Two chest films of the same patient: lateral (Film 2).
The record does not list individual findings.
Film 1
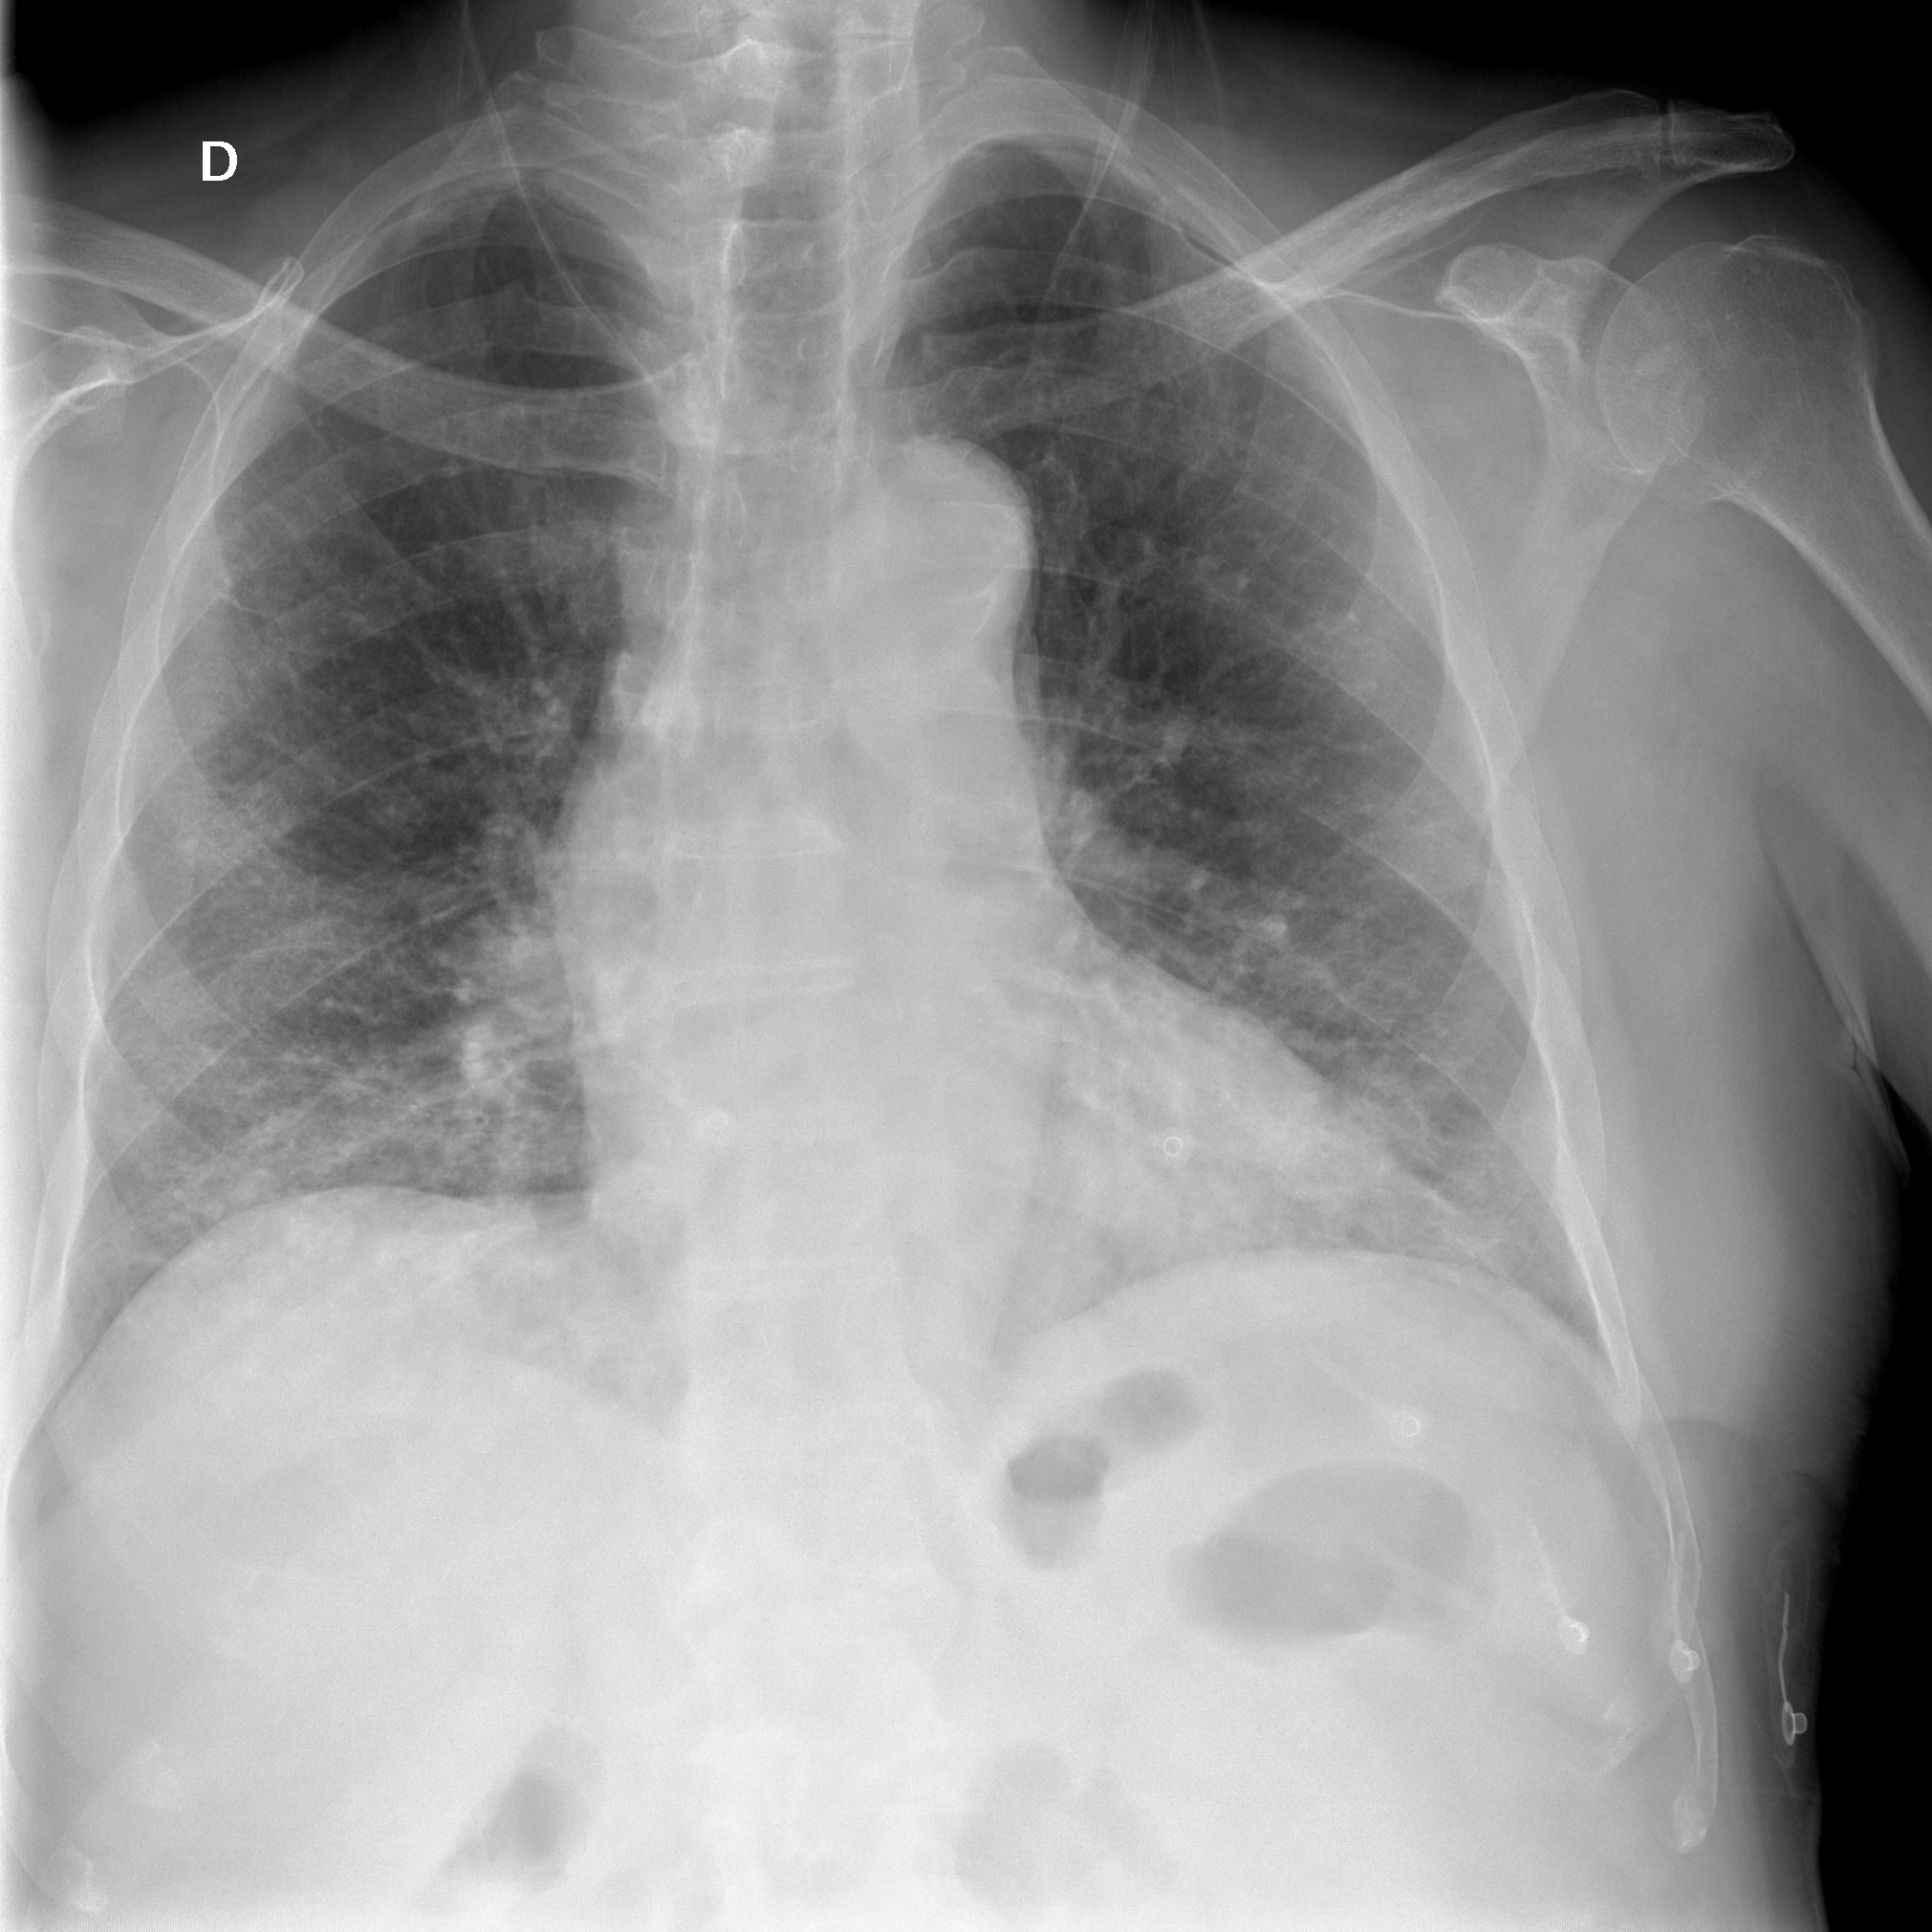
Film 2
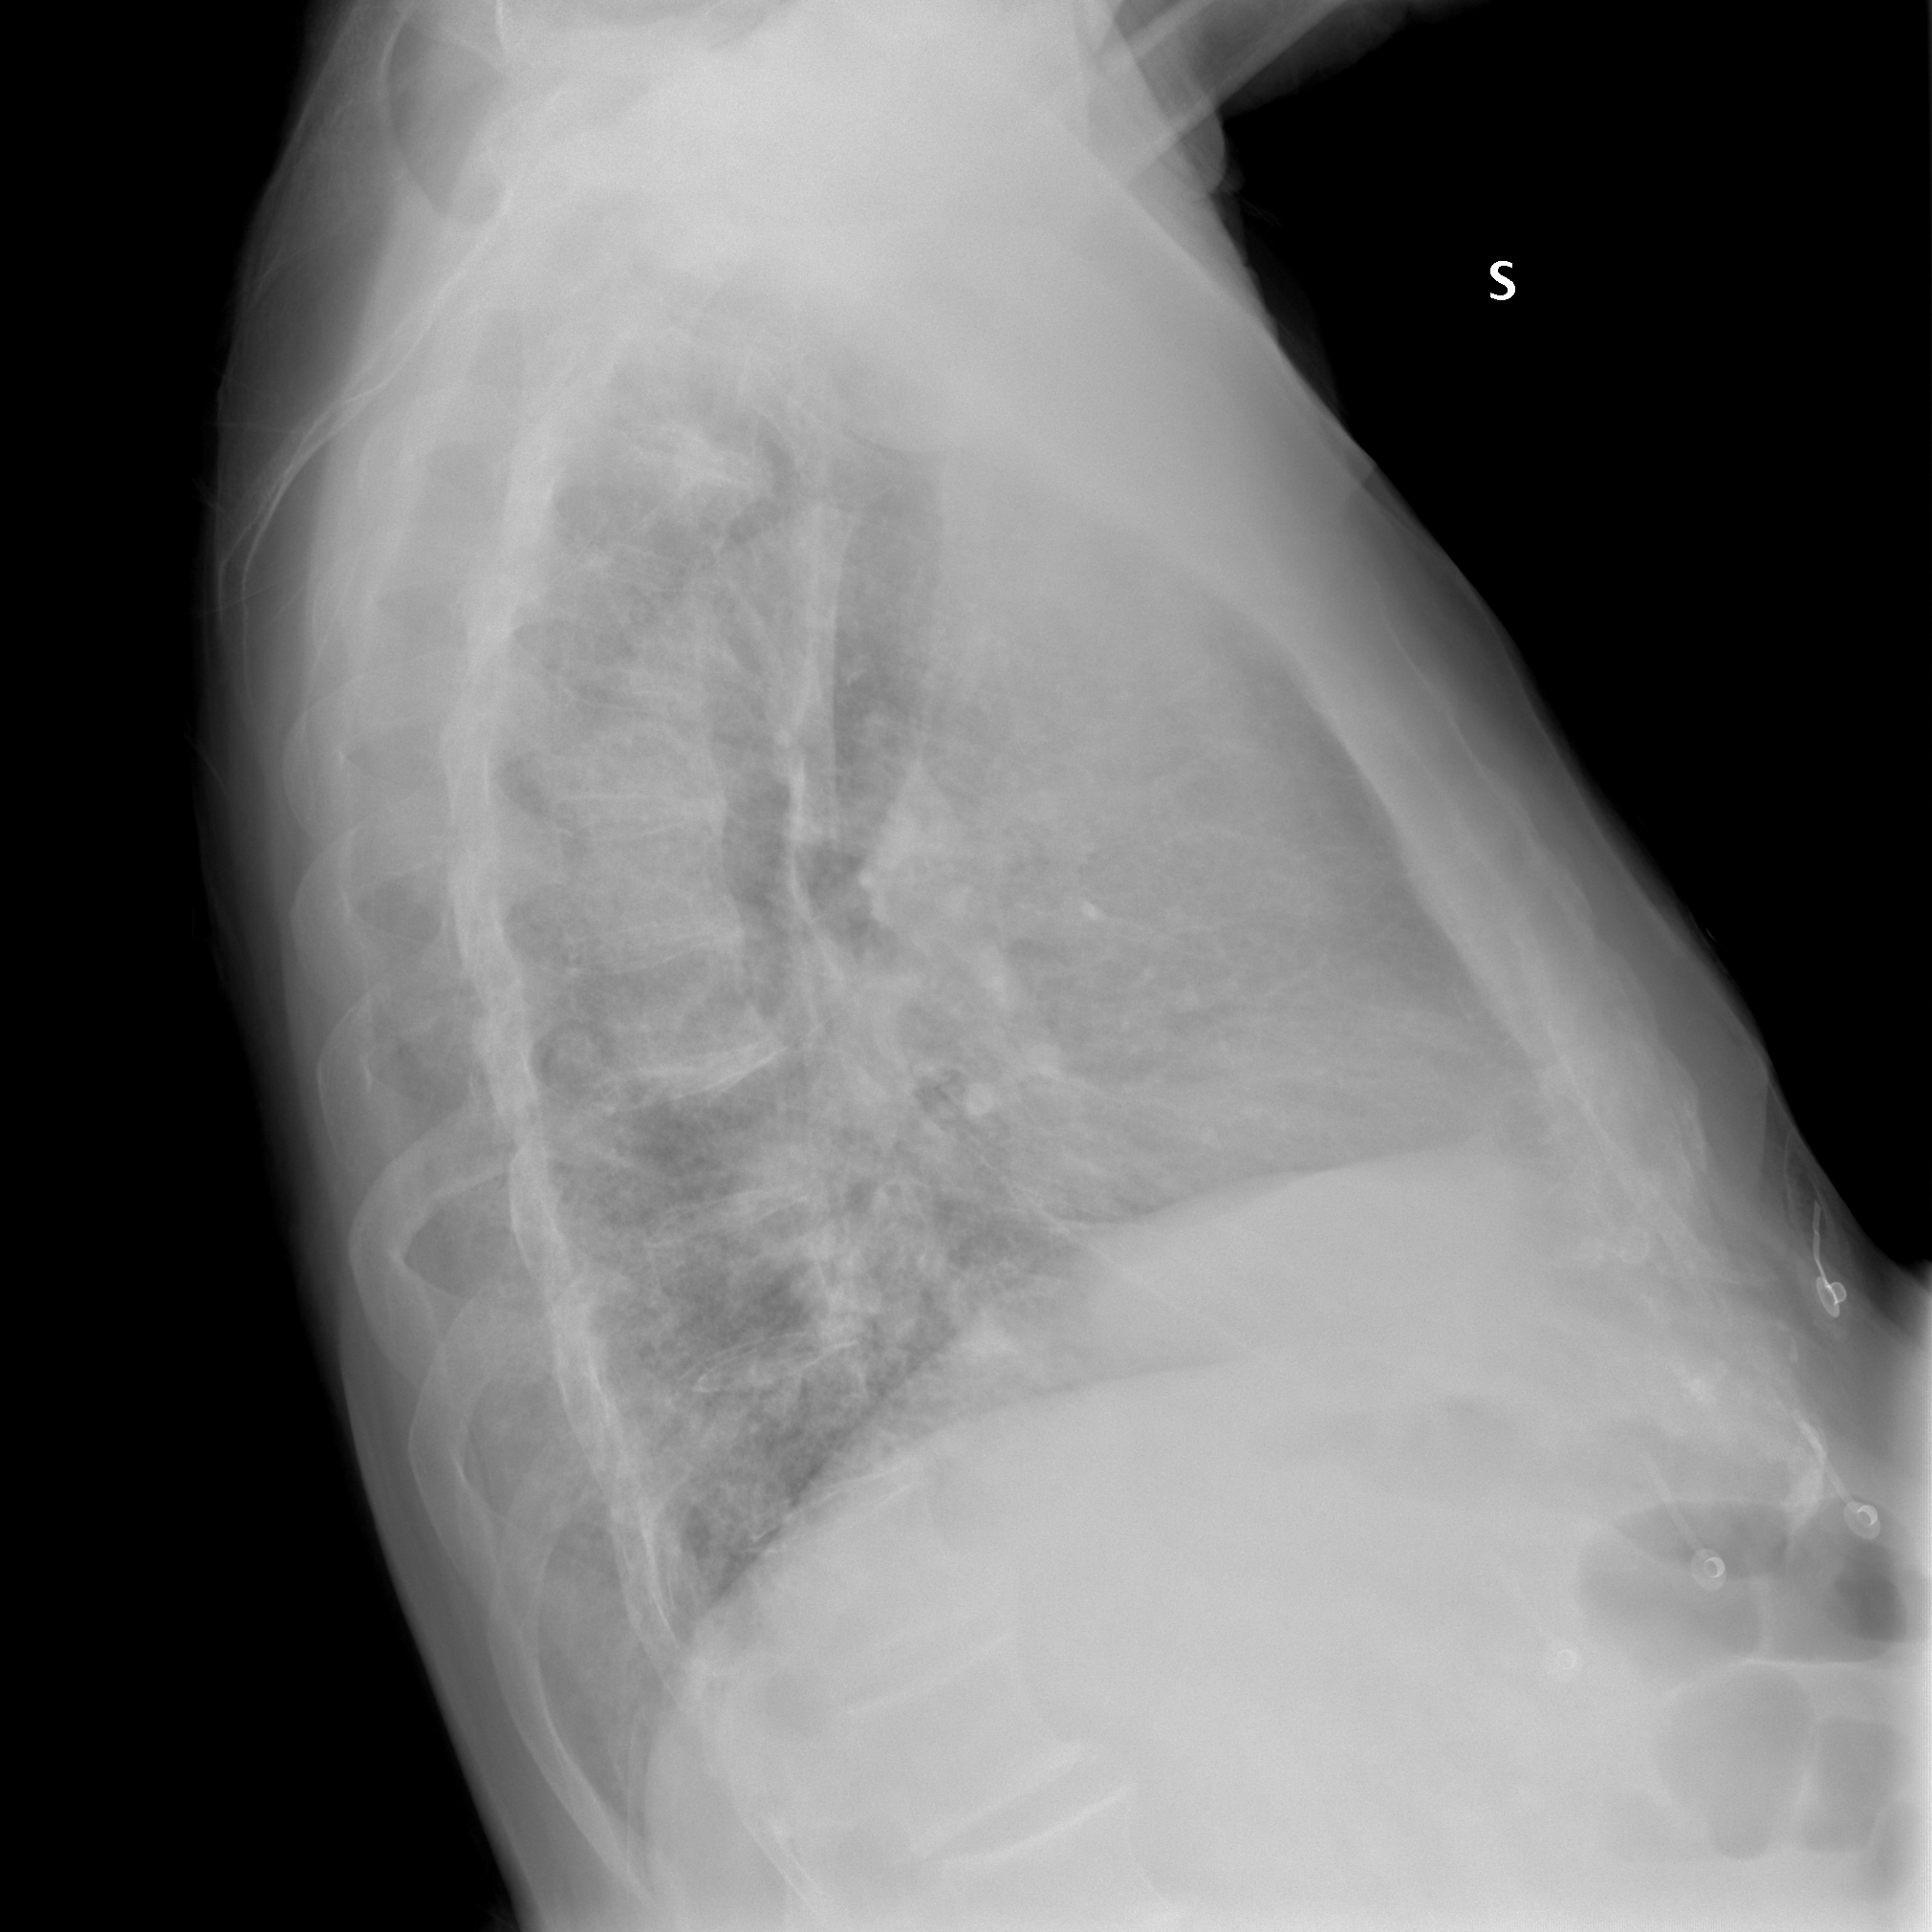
Laboratory testing of a nasopharyngeal swab was positive for SARS-CoV-2.